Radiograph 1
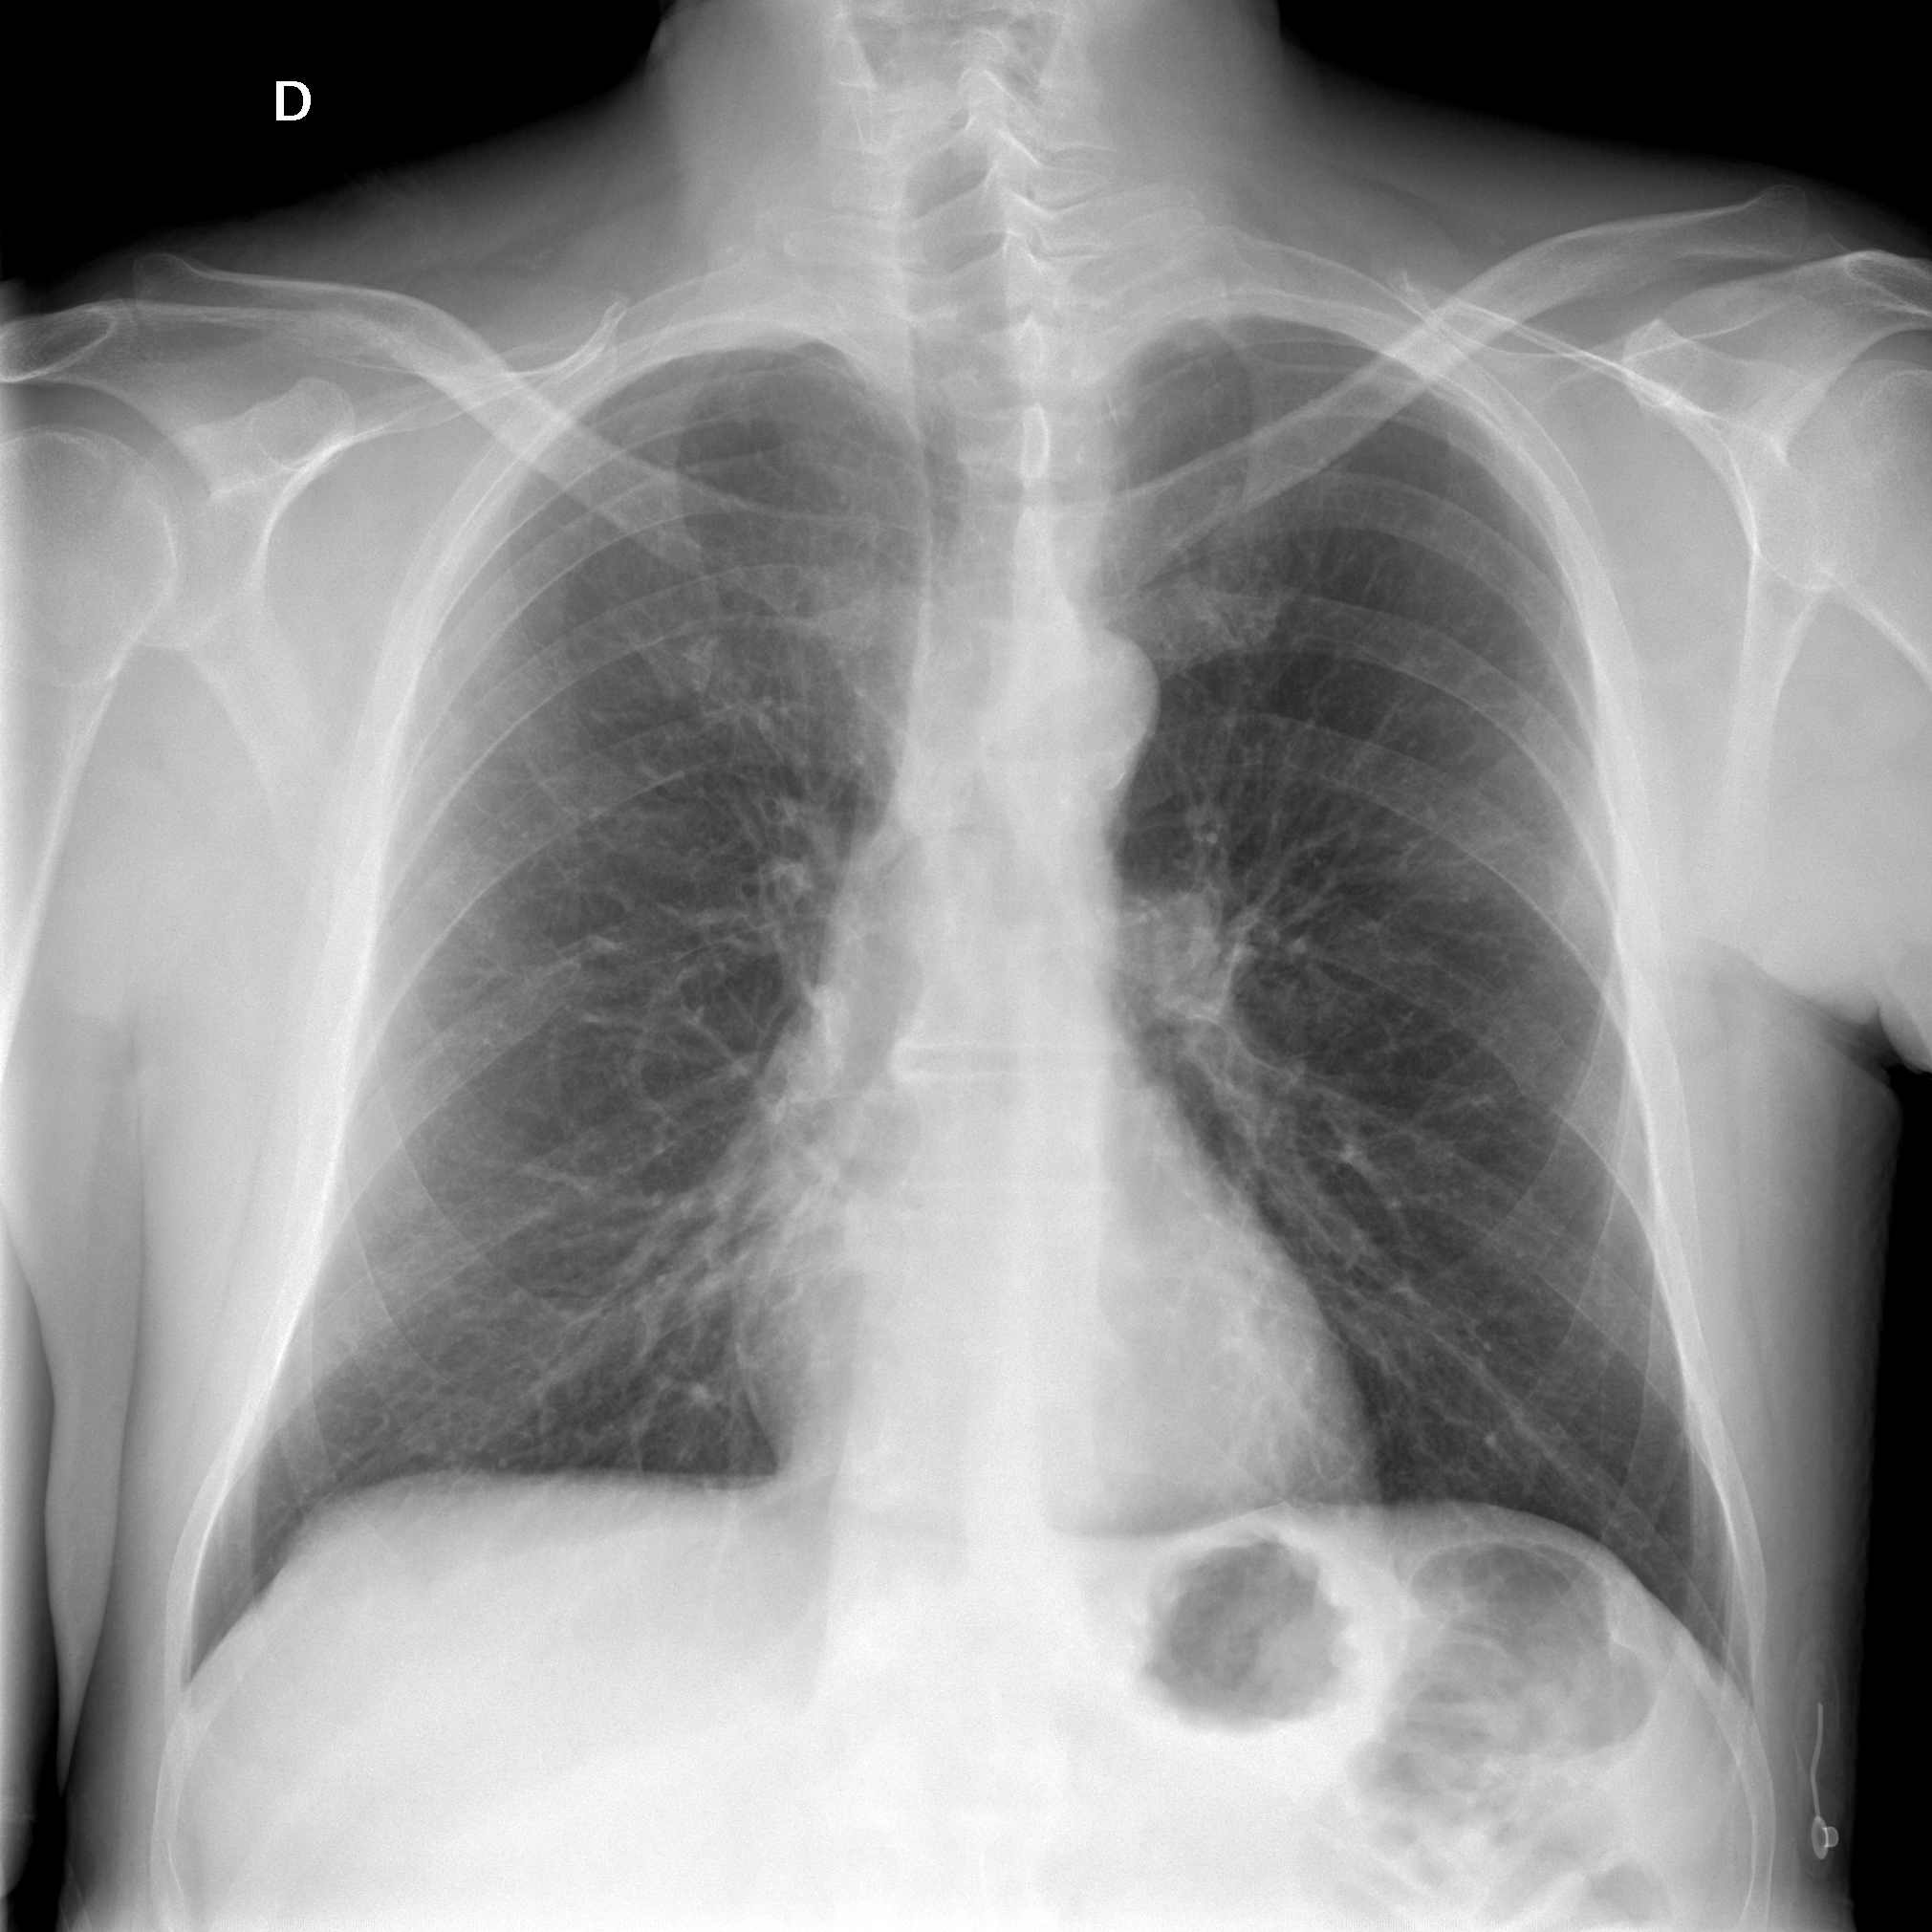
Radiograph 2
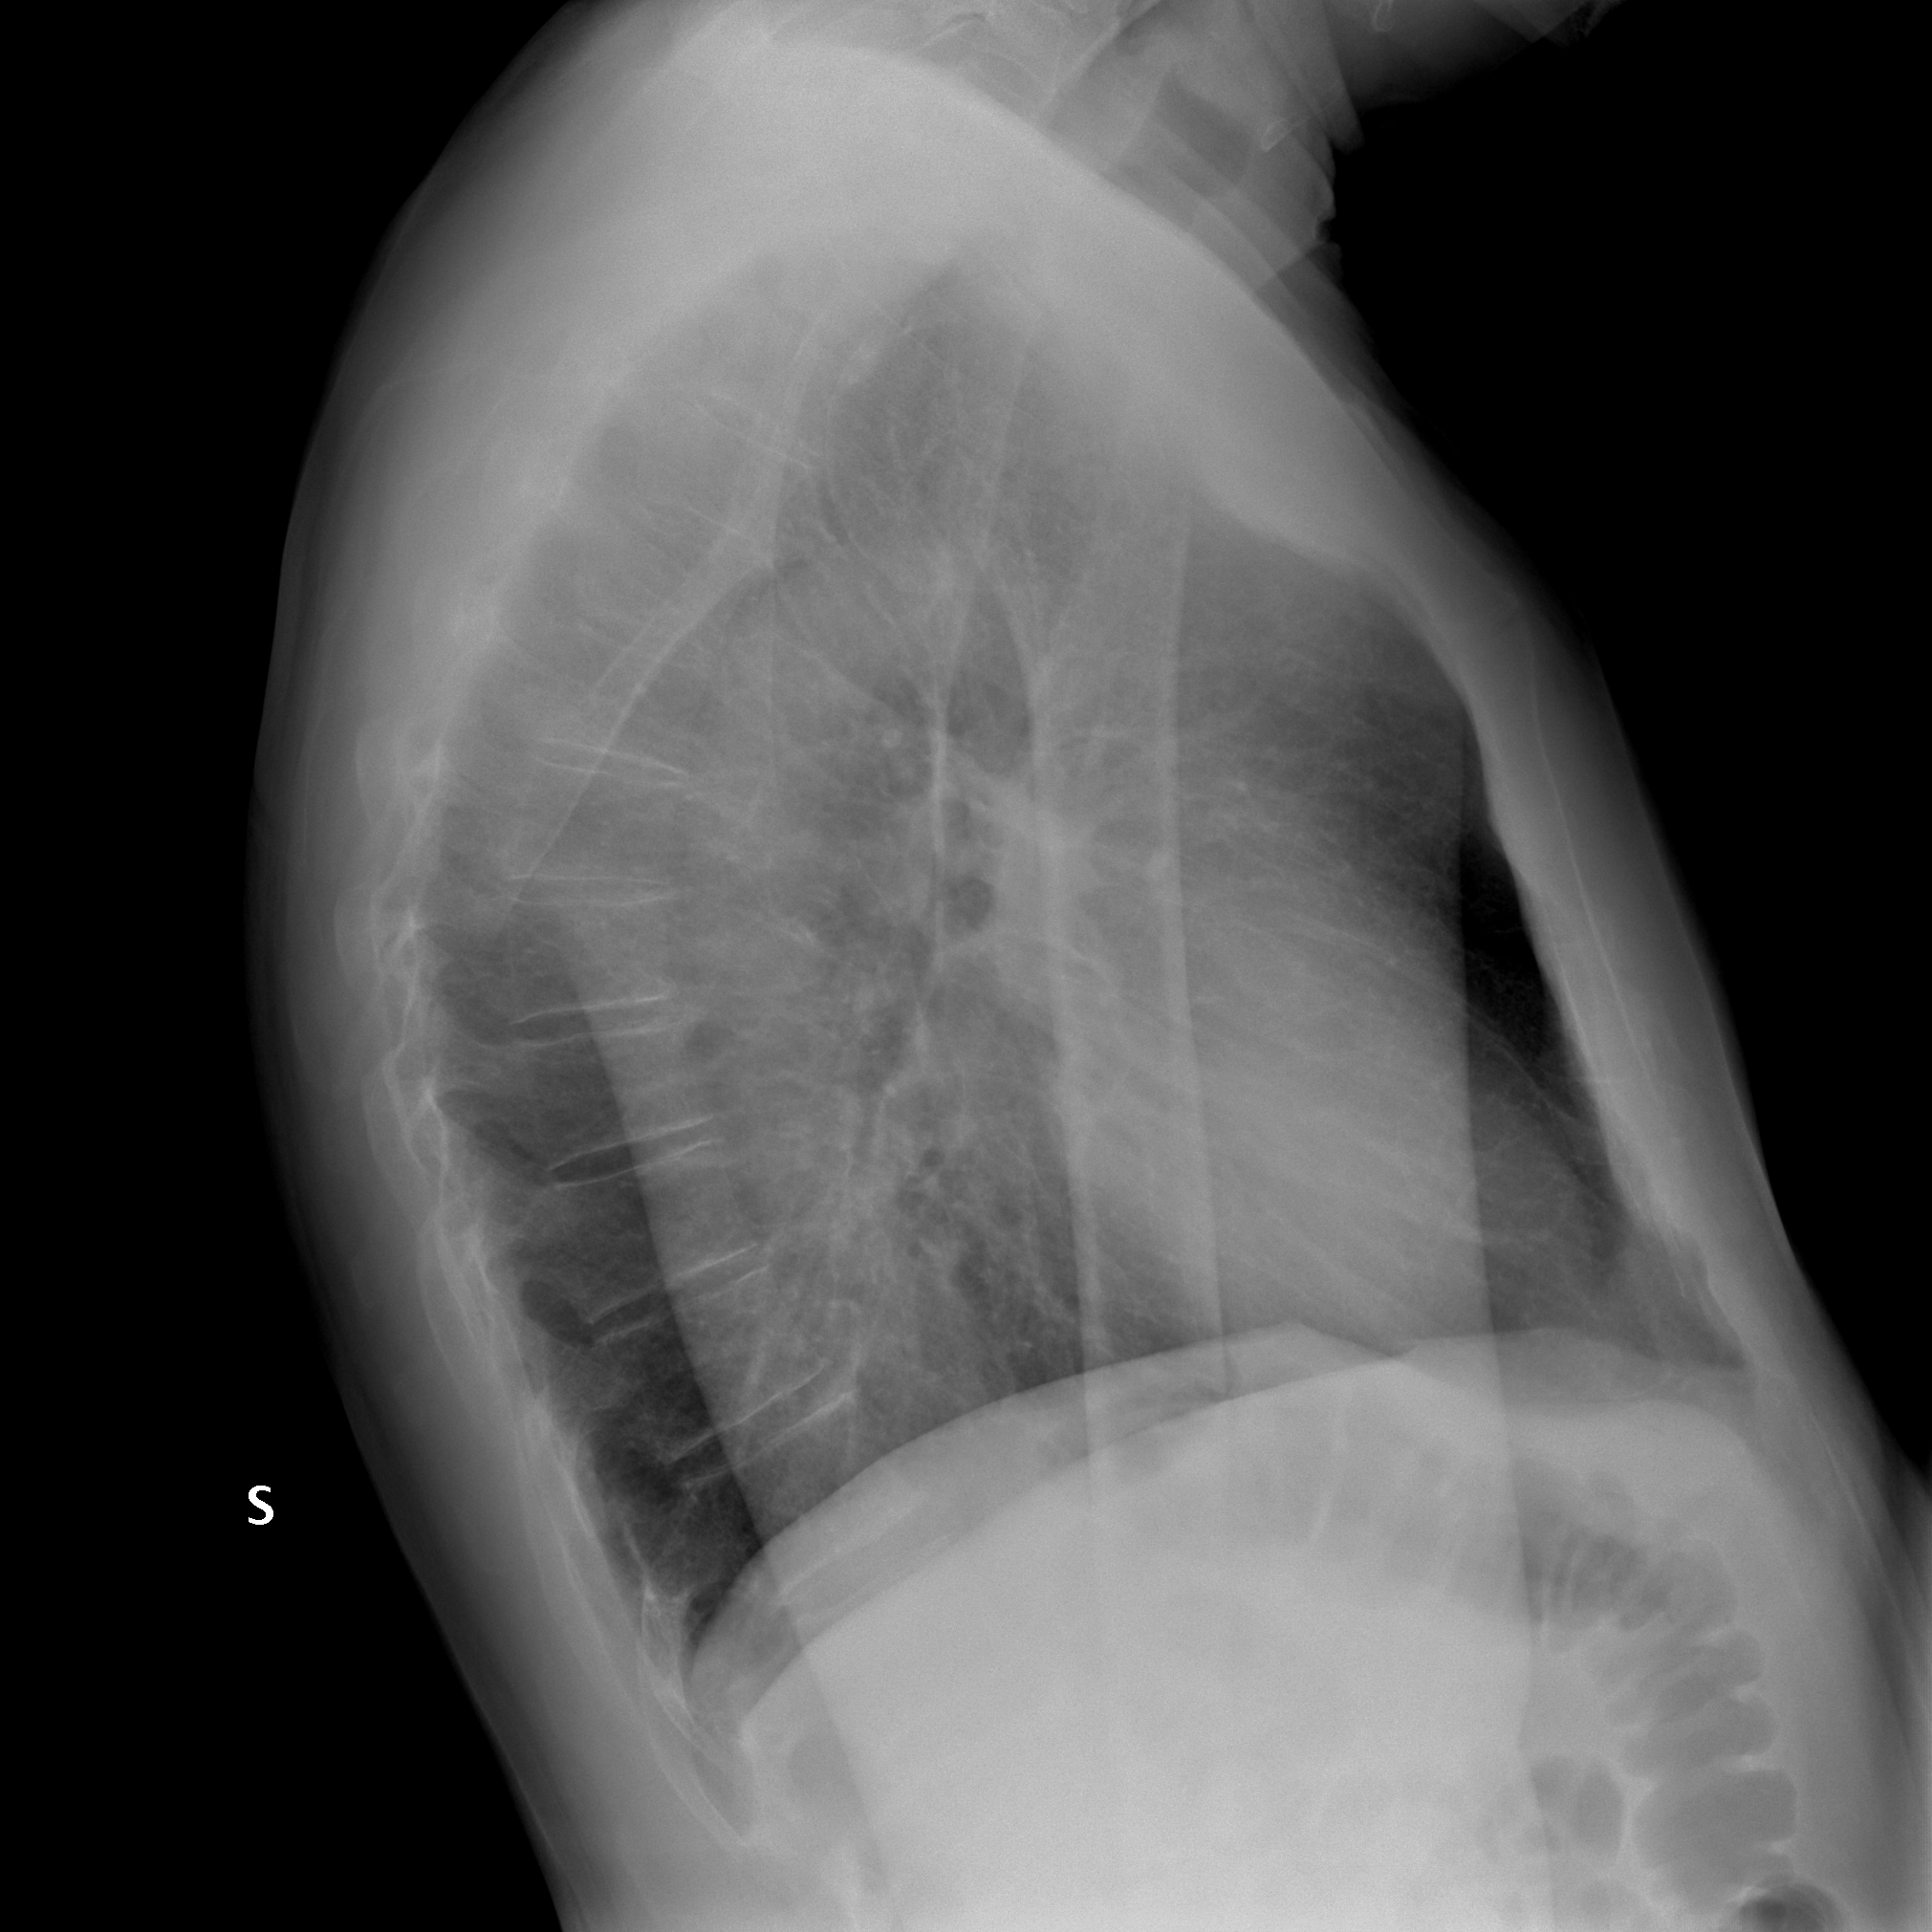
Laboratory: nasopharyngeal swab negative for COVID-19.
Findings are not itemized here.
Examination: chest radiography. Views: PA (Radiograph 1), lateral (Radiograph 2).
The examination was labelled as showing no apparent lung abnormality.